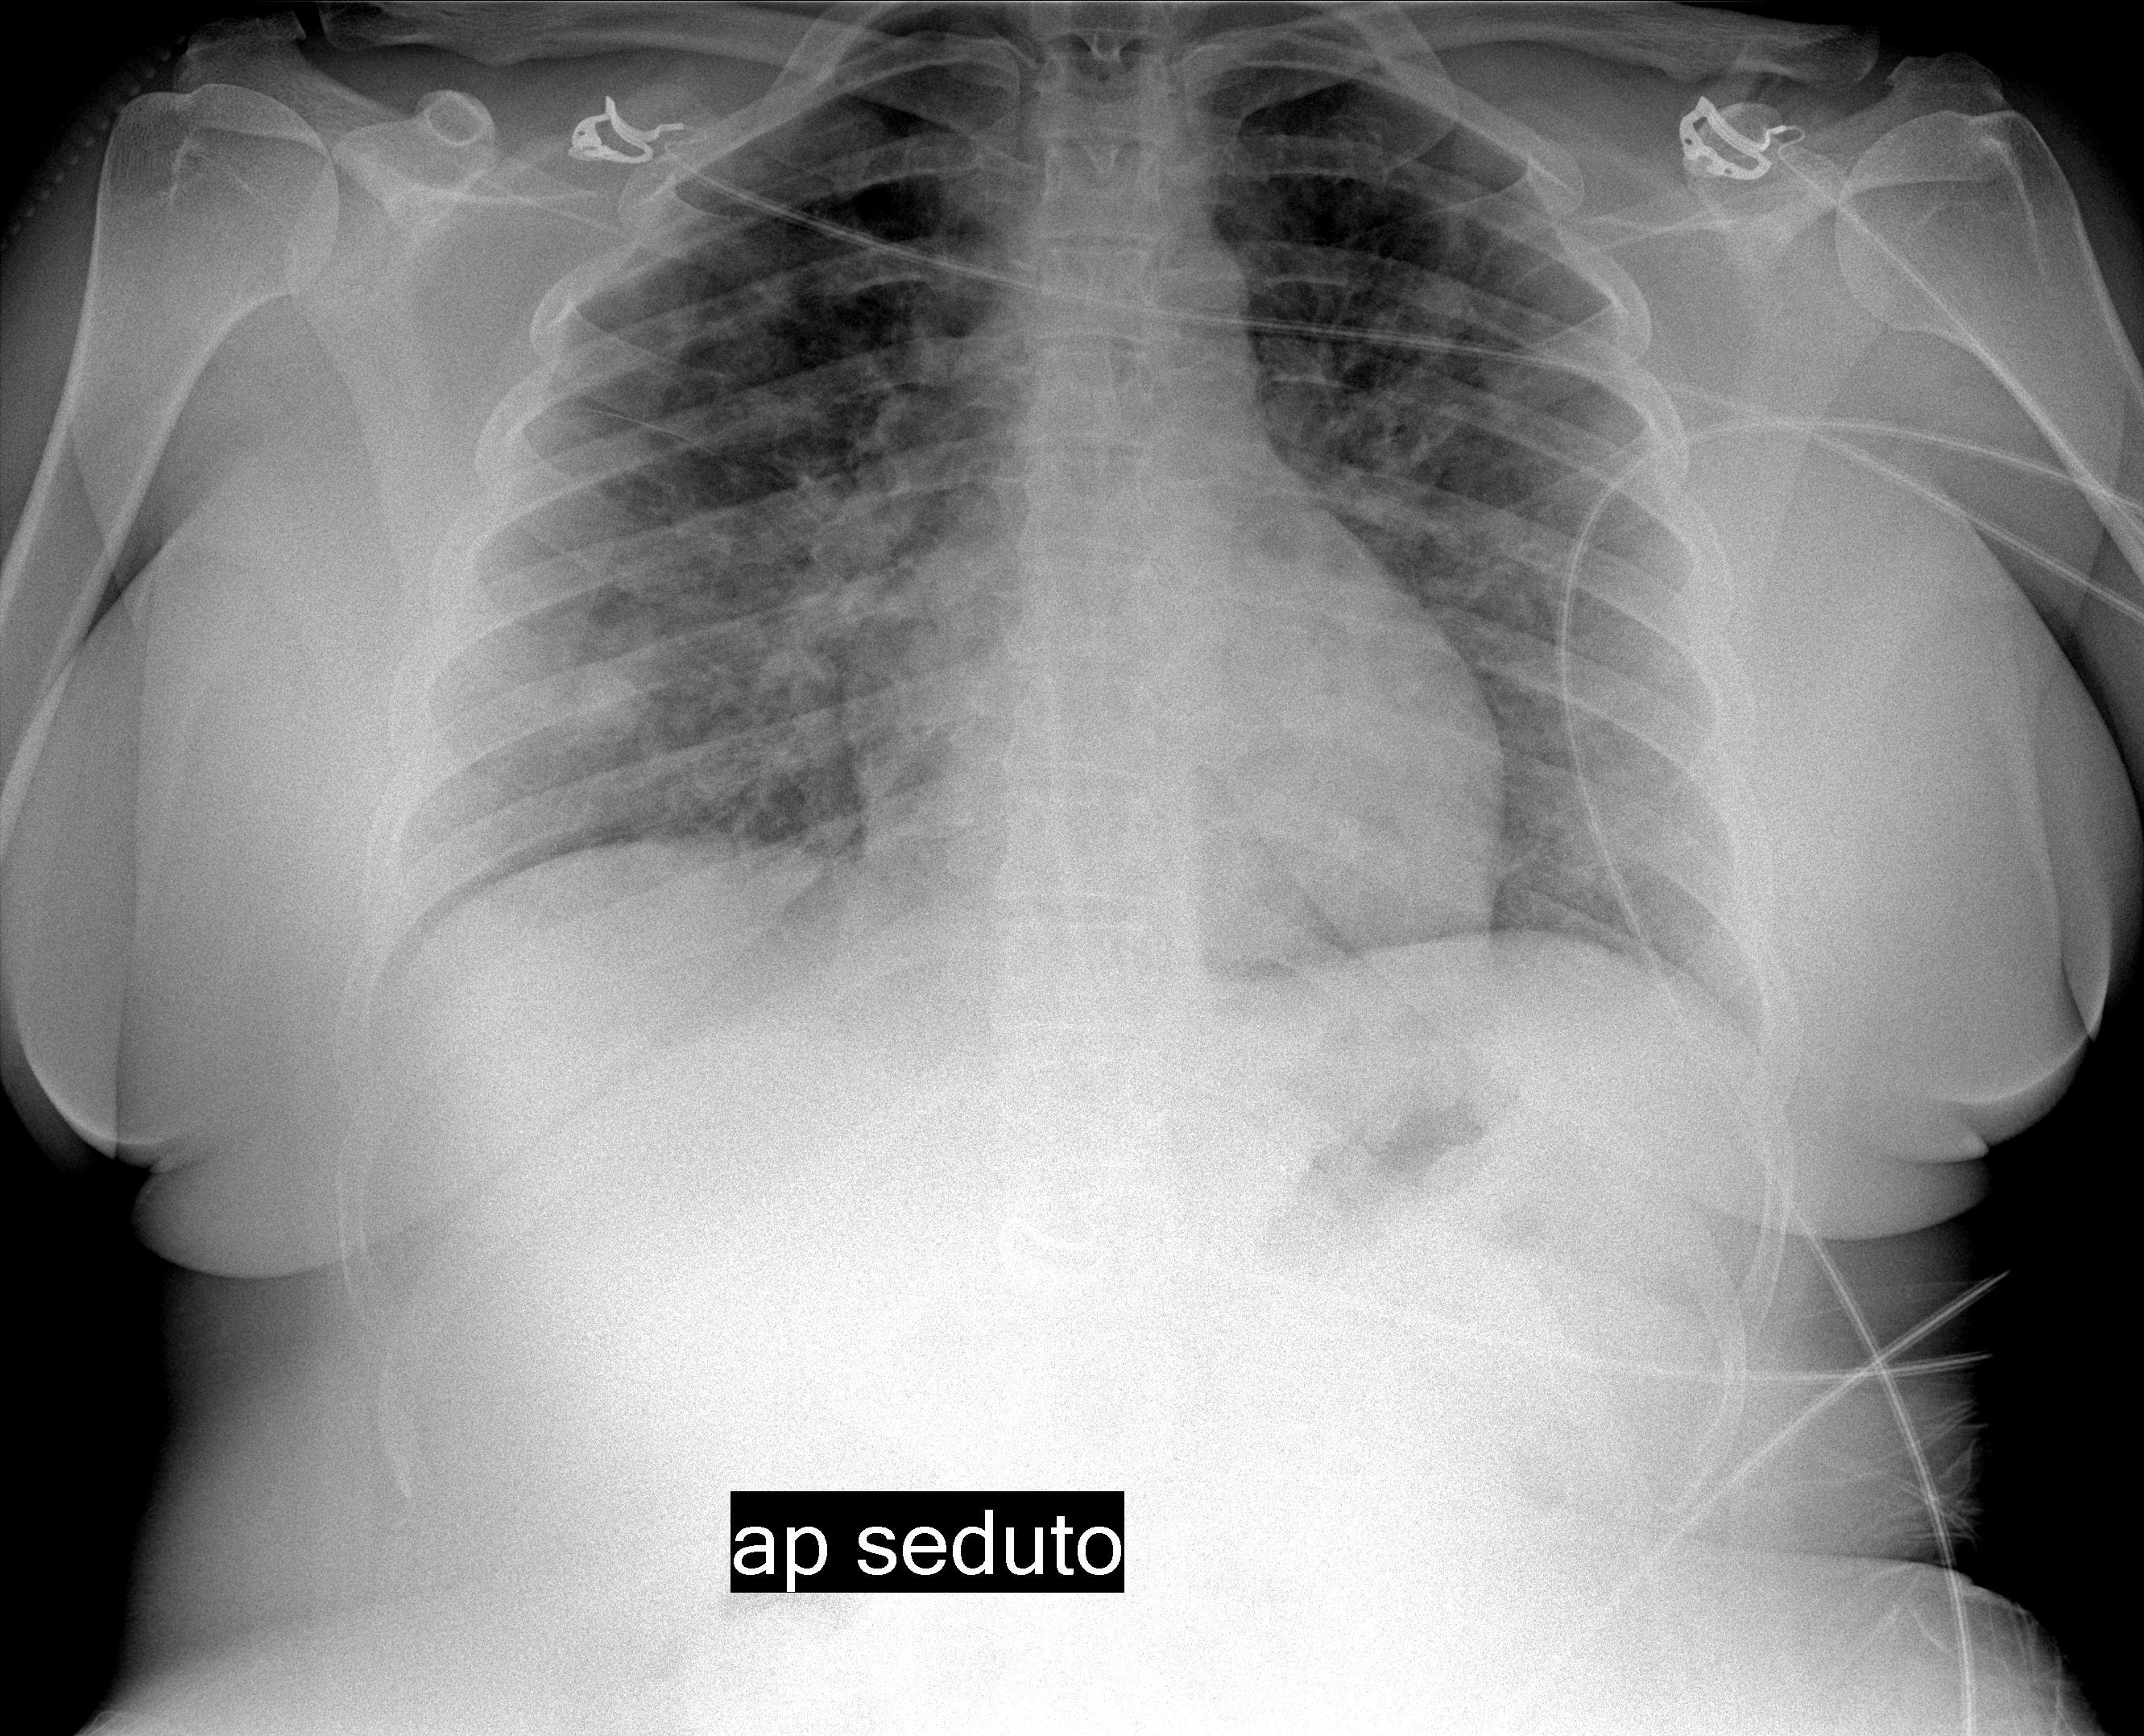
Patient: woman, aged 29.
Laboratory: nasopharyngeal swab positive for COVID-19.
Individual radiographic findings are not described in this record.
Chest X-ray, anteroposterior (AP) projection.
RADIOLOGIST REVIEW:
Abnormal (finding recorded).